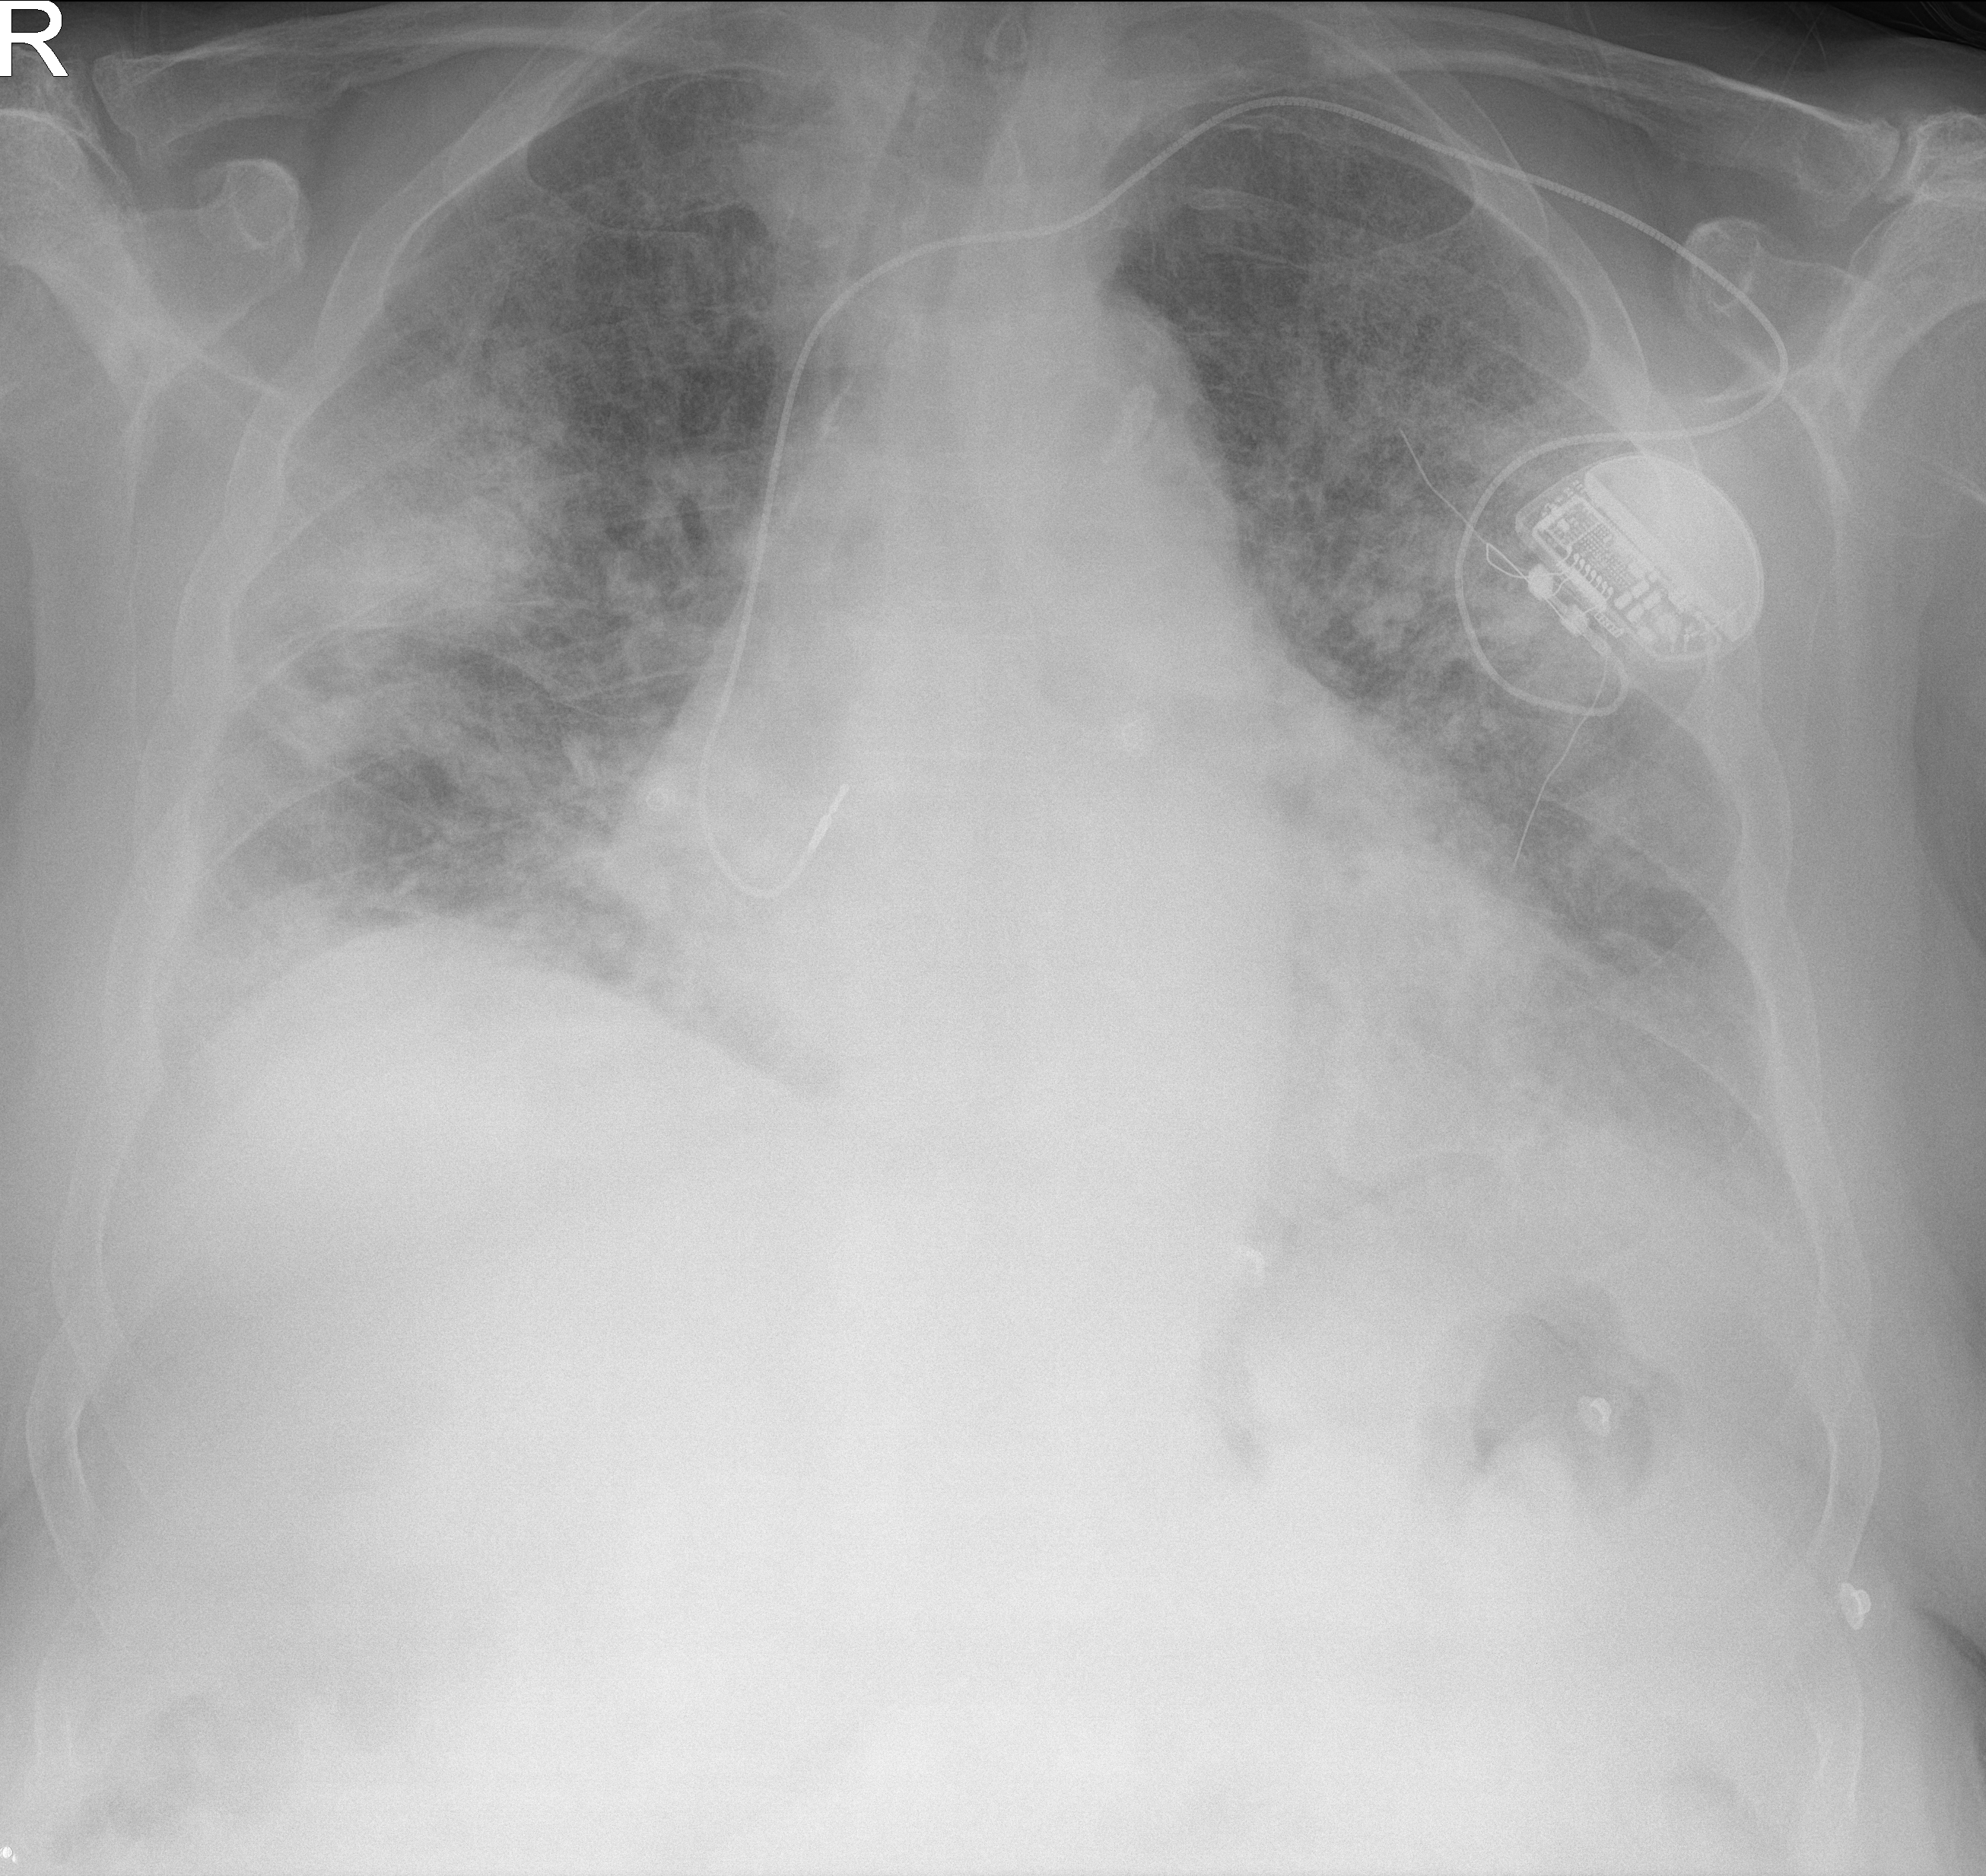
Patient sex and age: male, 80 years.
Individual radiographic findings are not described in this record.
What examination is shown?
Plain film of the chest.
The nasopharyngeal swab was positive for SARS-CoV-2.